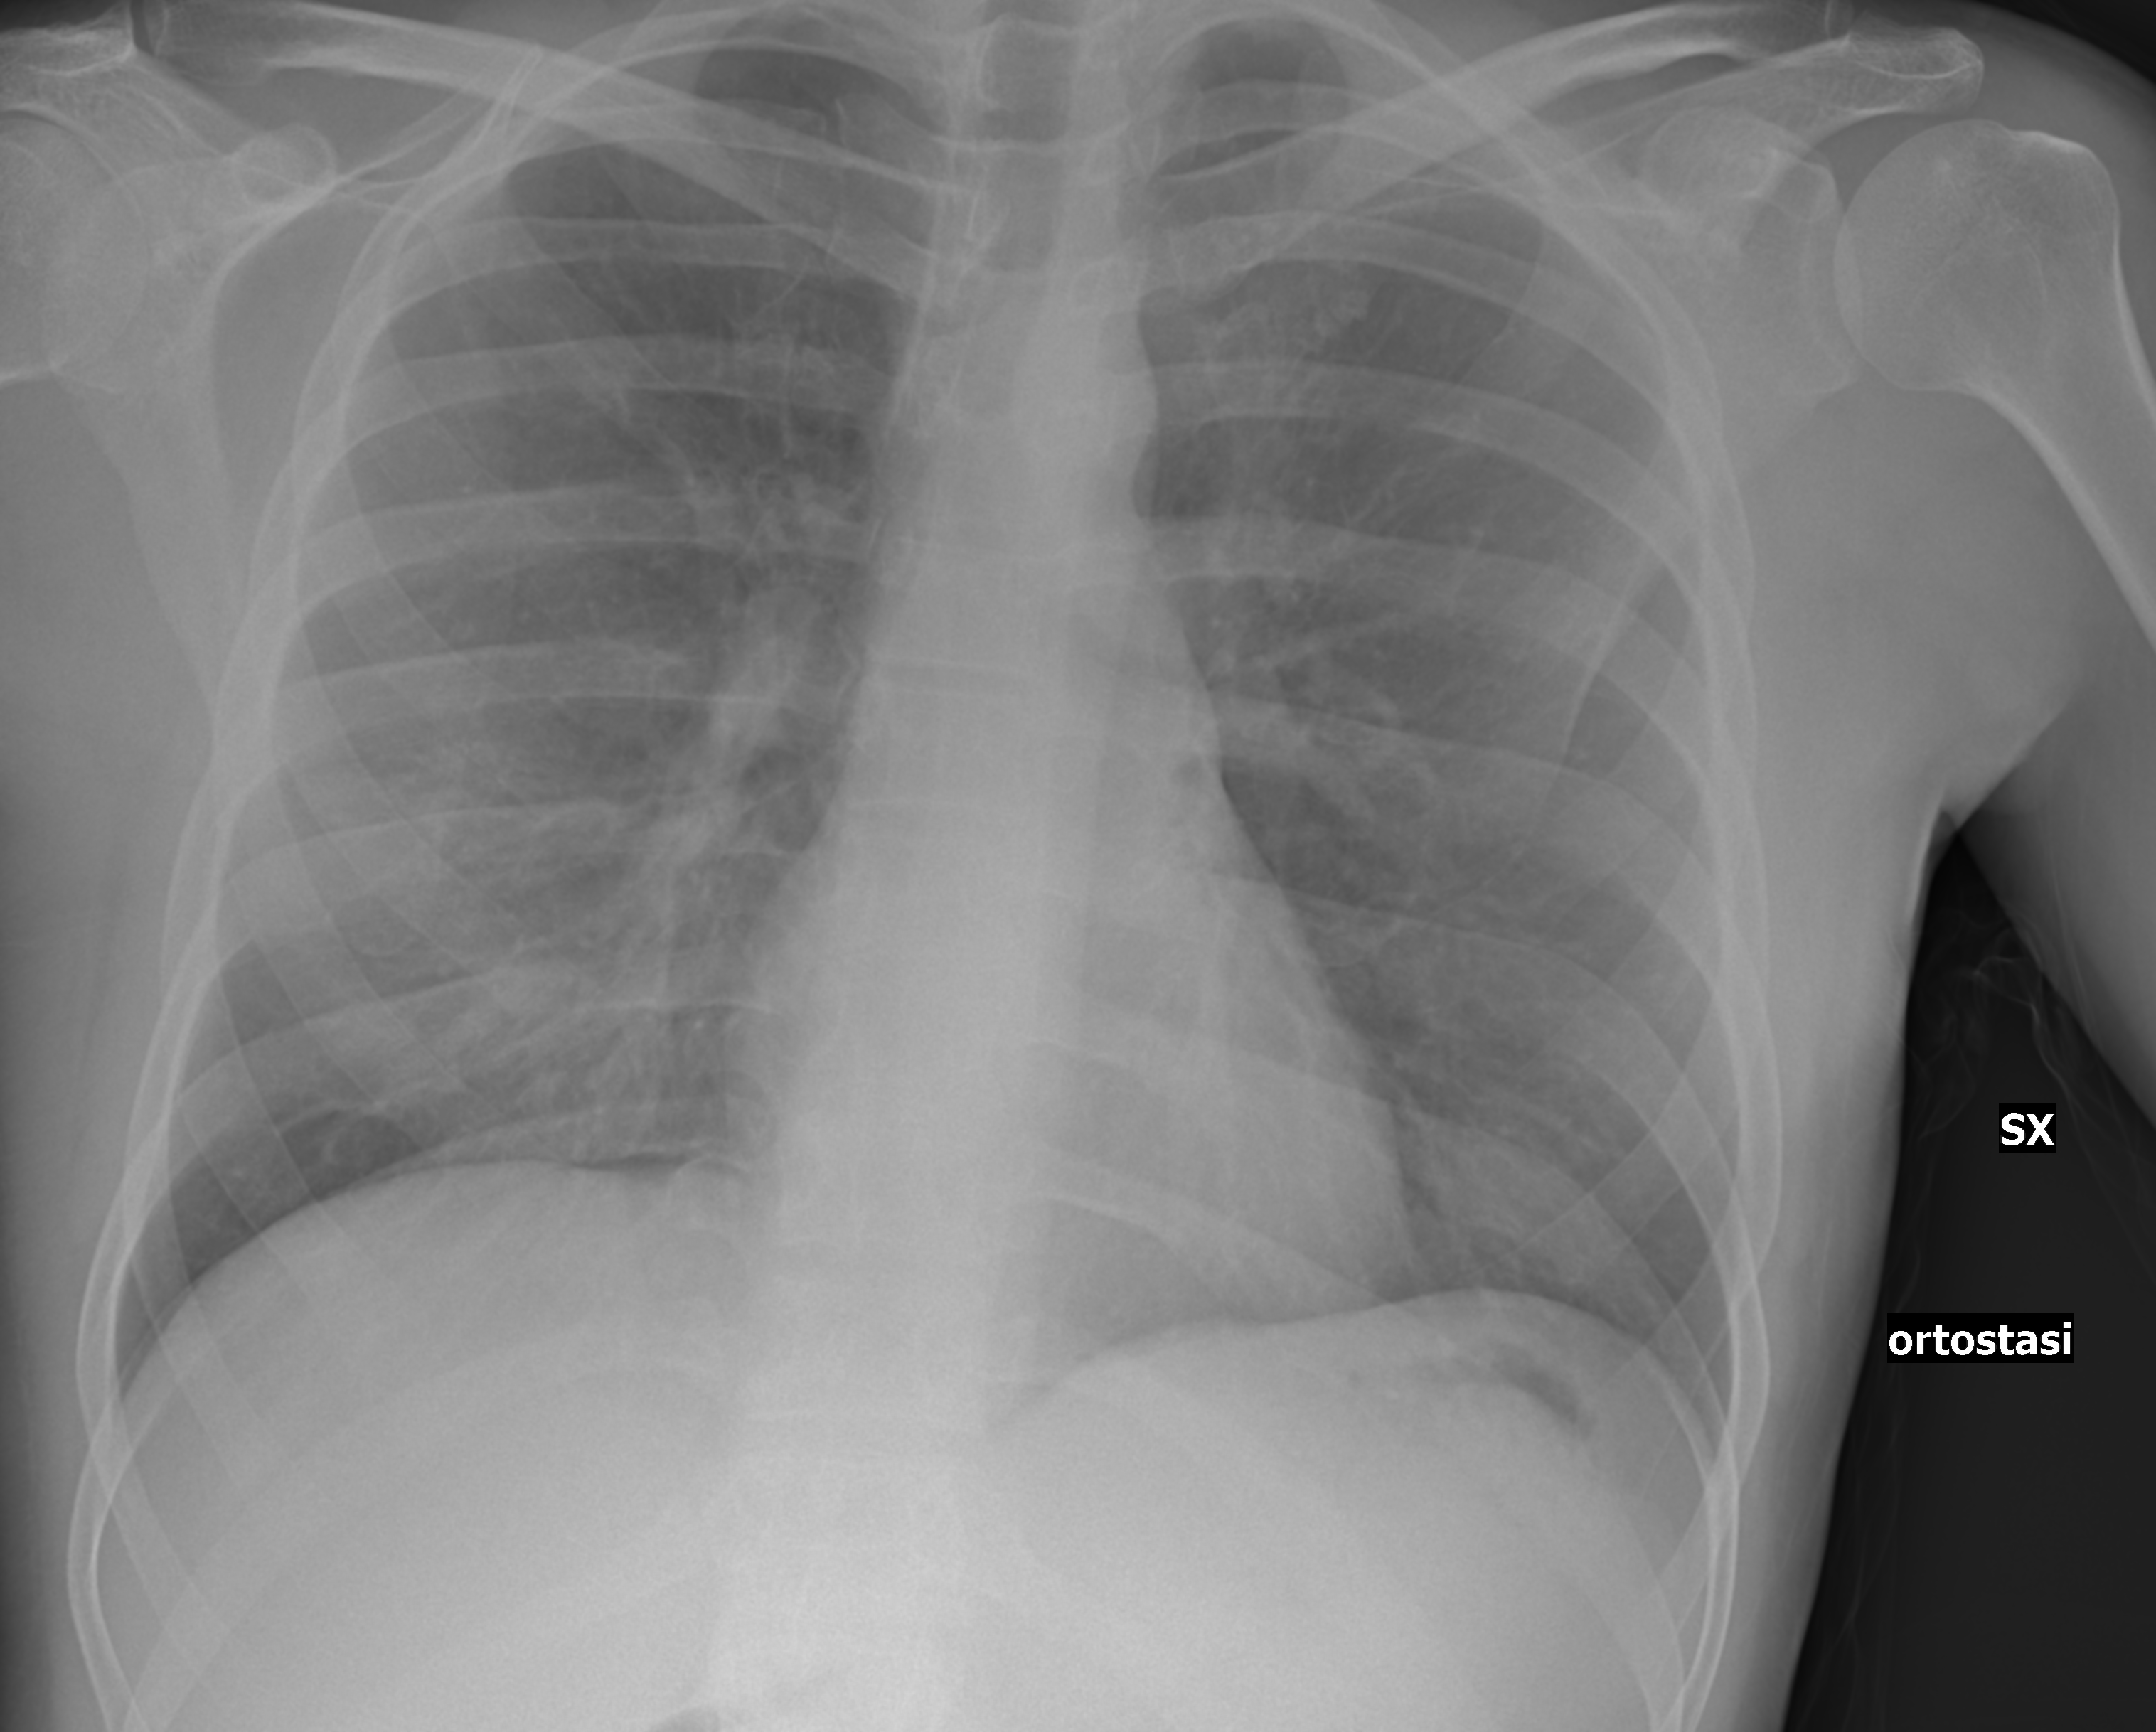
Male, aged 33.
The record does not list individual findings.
This is a radiograph of the chest.
SARS-CoV-2 swab:
Positive.